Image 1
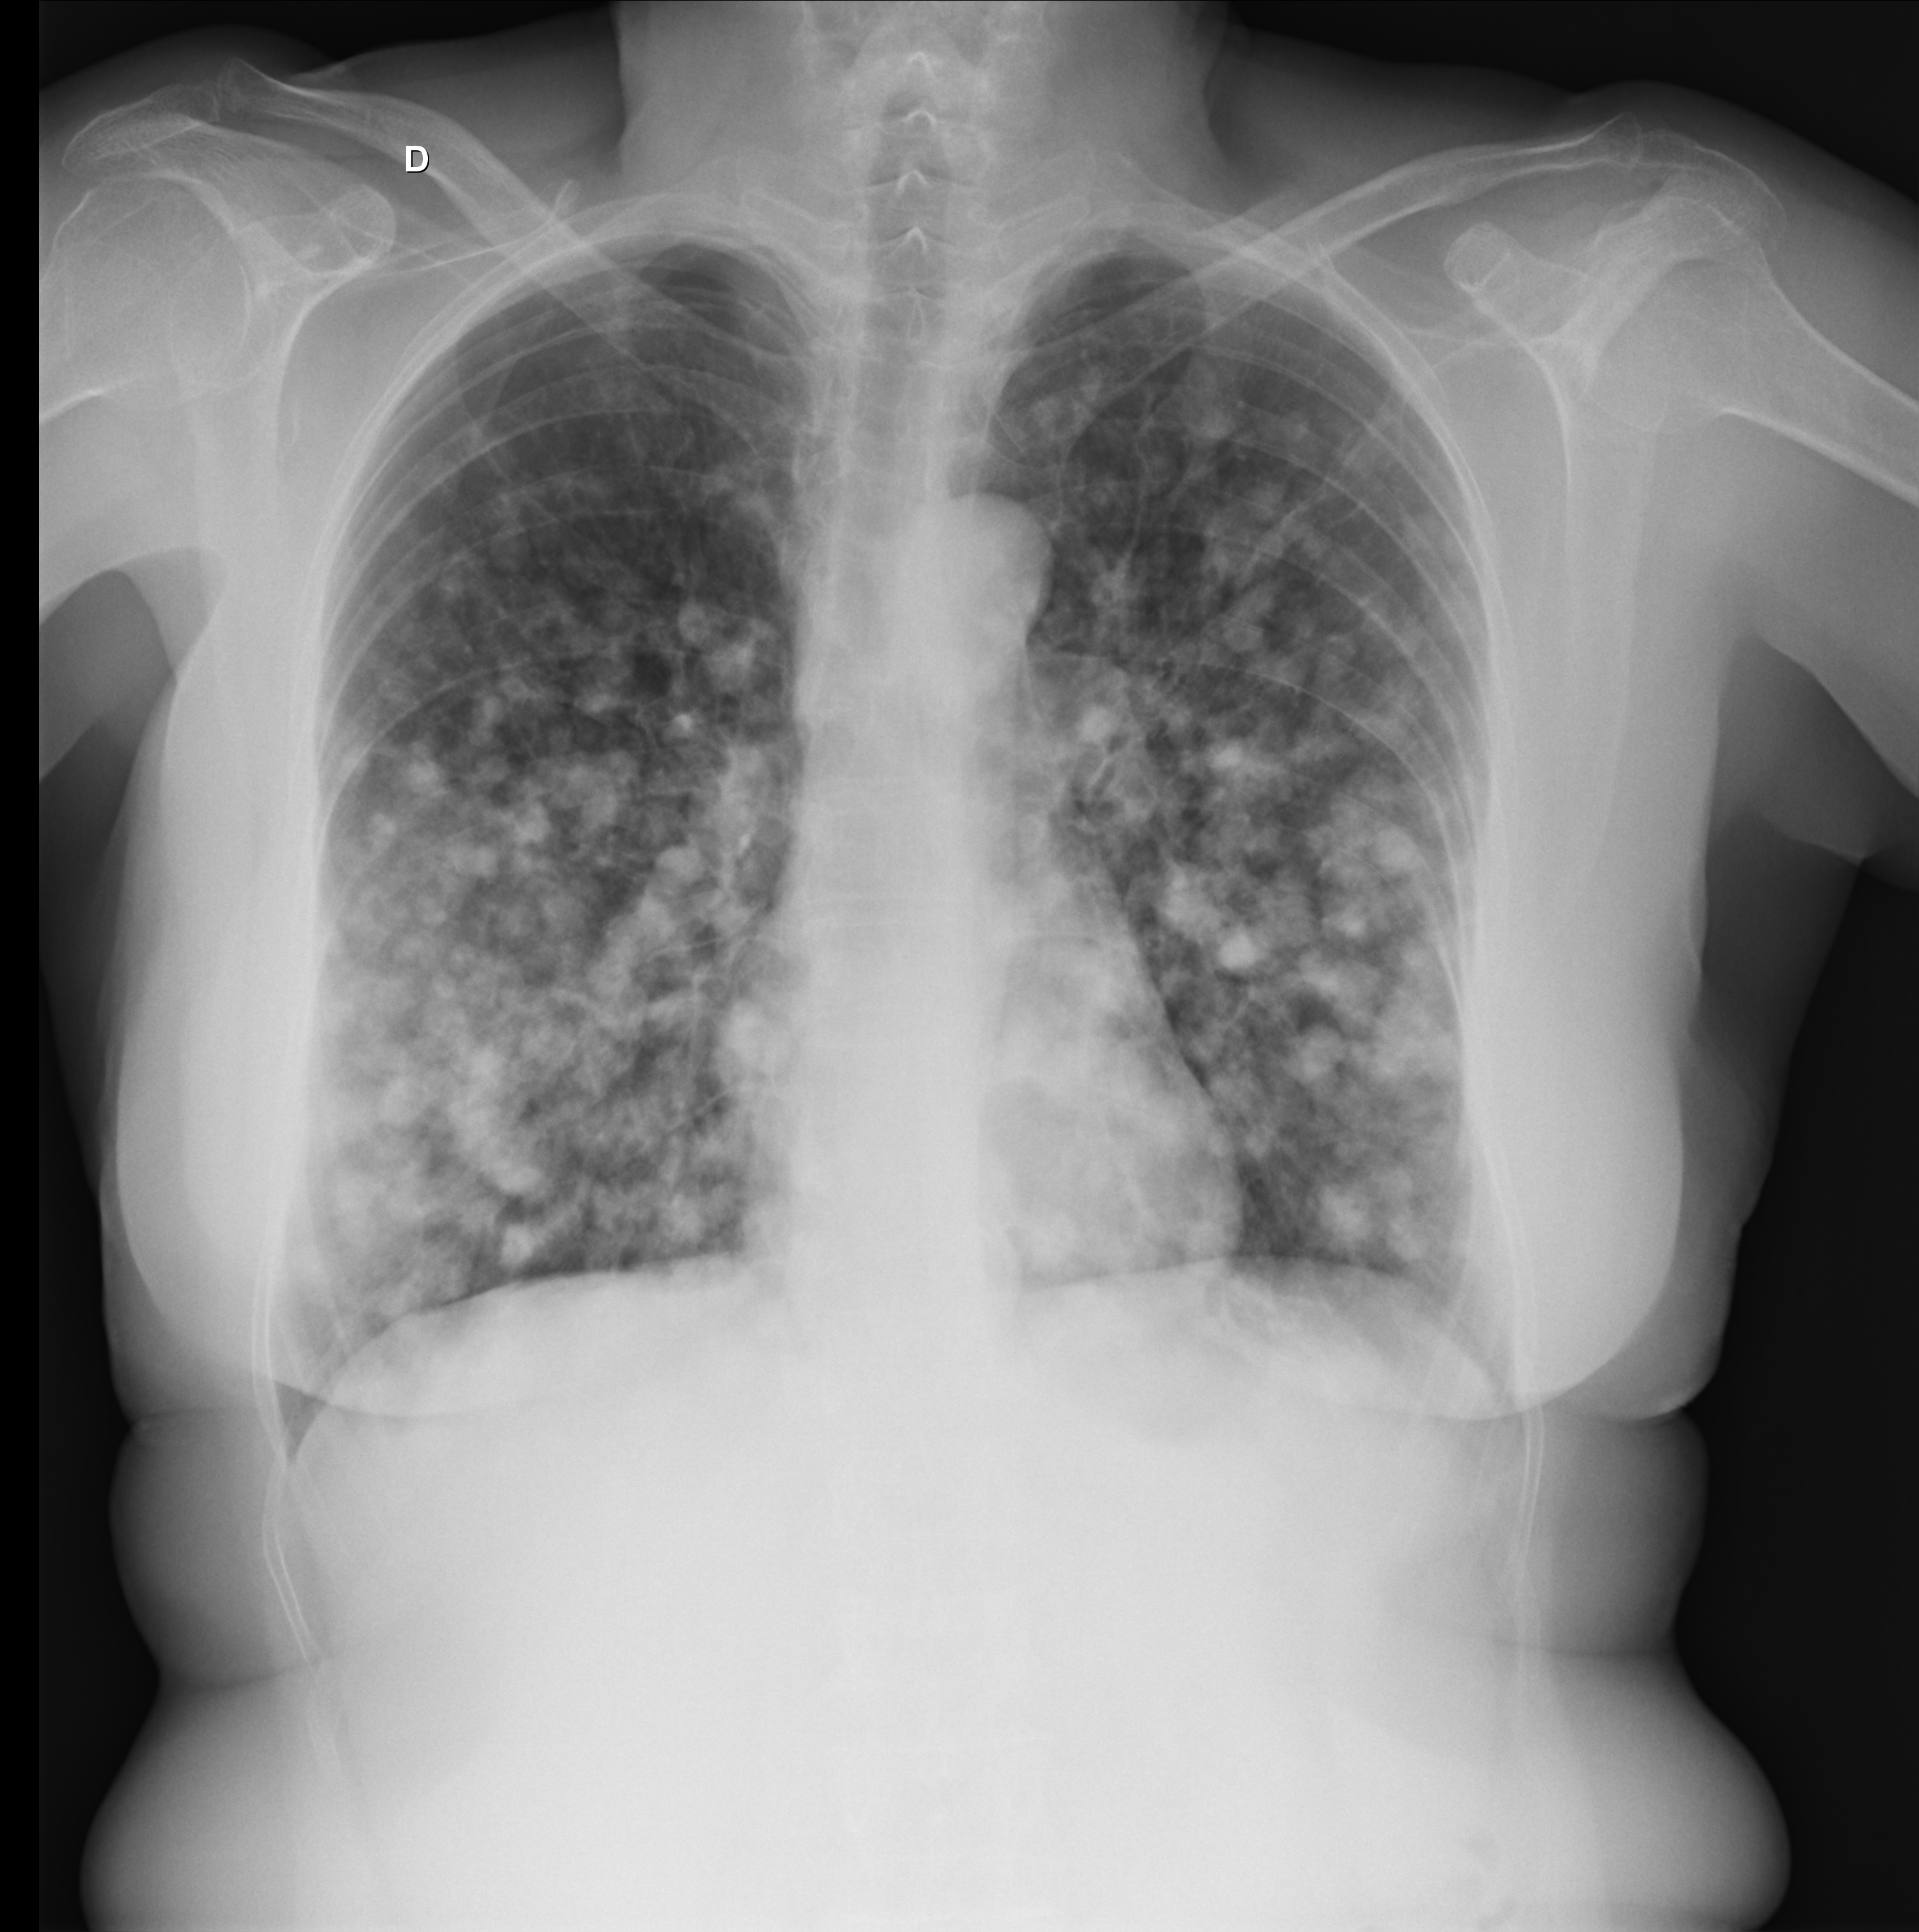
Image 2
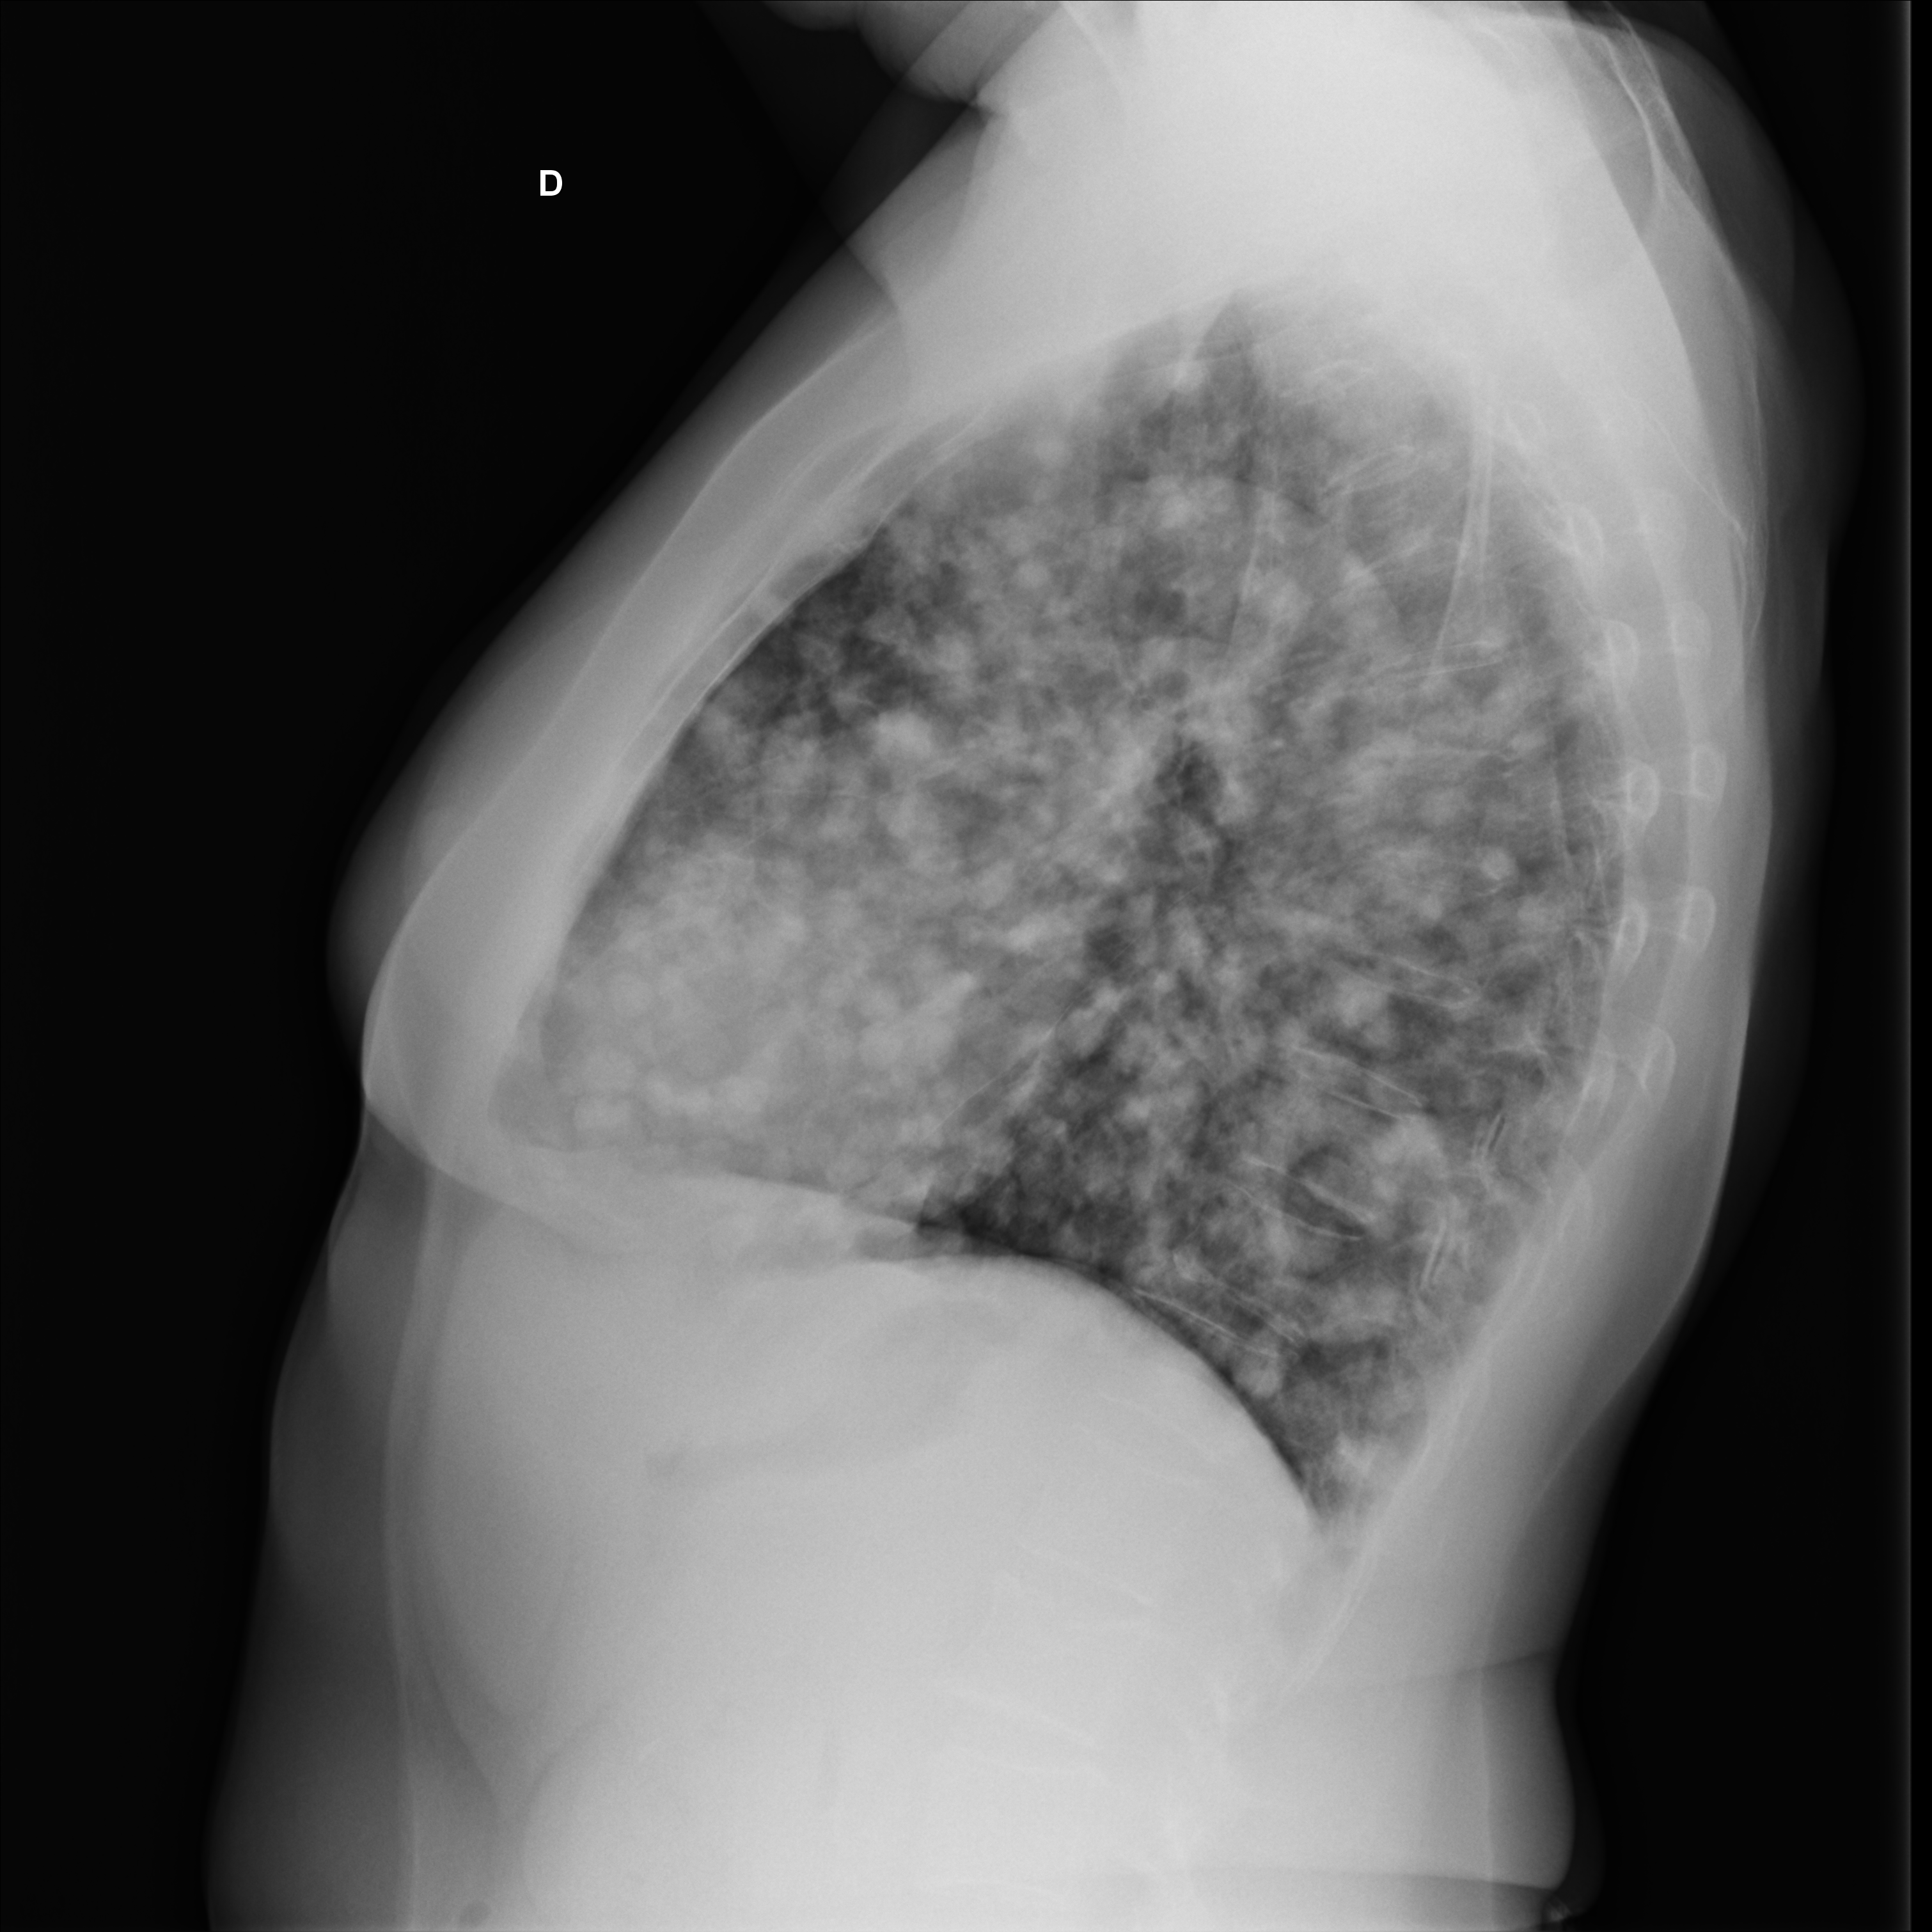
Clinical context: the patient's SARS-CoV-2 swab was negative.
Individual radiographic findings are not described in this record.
{"exam": "chest X-ray", "projection": "PA (Image 1), lateral (Image 2)", "recorded_assessment": "abnormal finding present"}